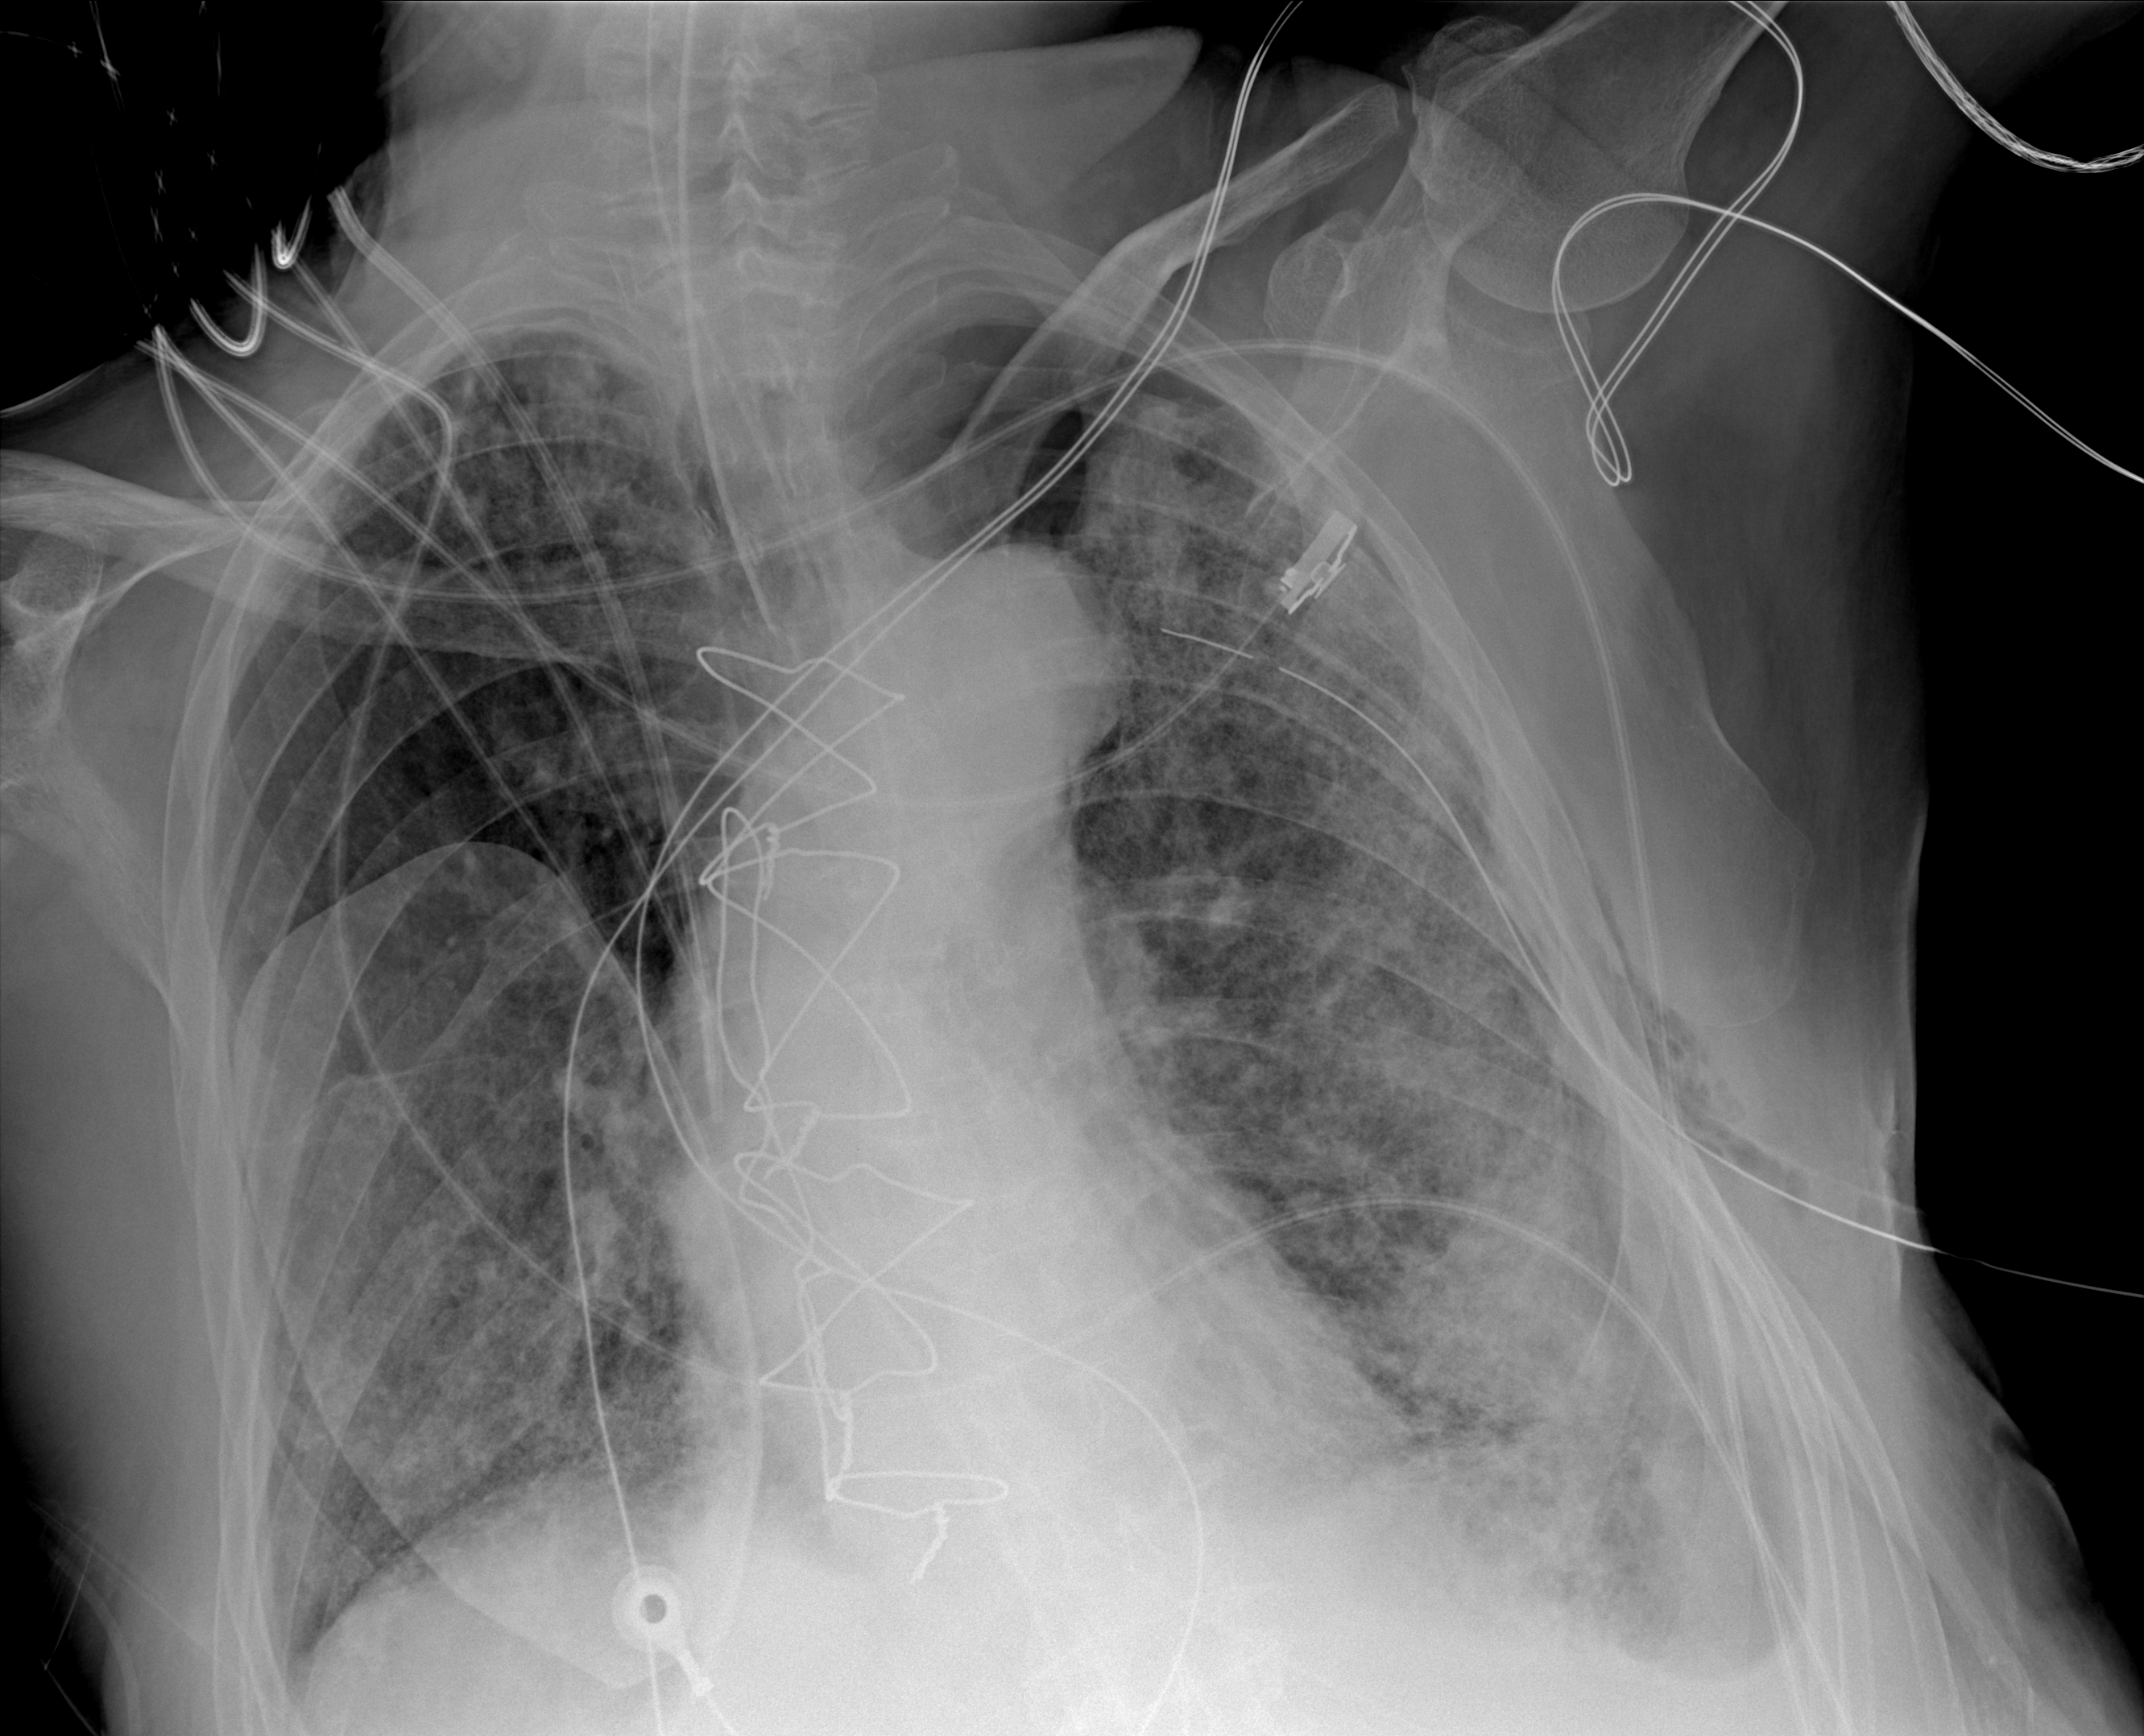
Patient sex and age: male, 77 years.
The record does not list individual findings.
Radiograph of the thorax, anteroposterior (AP) projection.
LABORATORY (SARS-CoV-2, nasopharyngeal swab):
Positive (virus detected).
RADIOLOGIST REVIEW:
Radiological finding recorded.